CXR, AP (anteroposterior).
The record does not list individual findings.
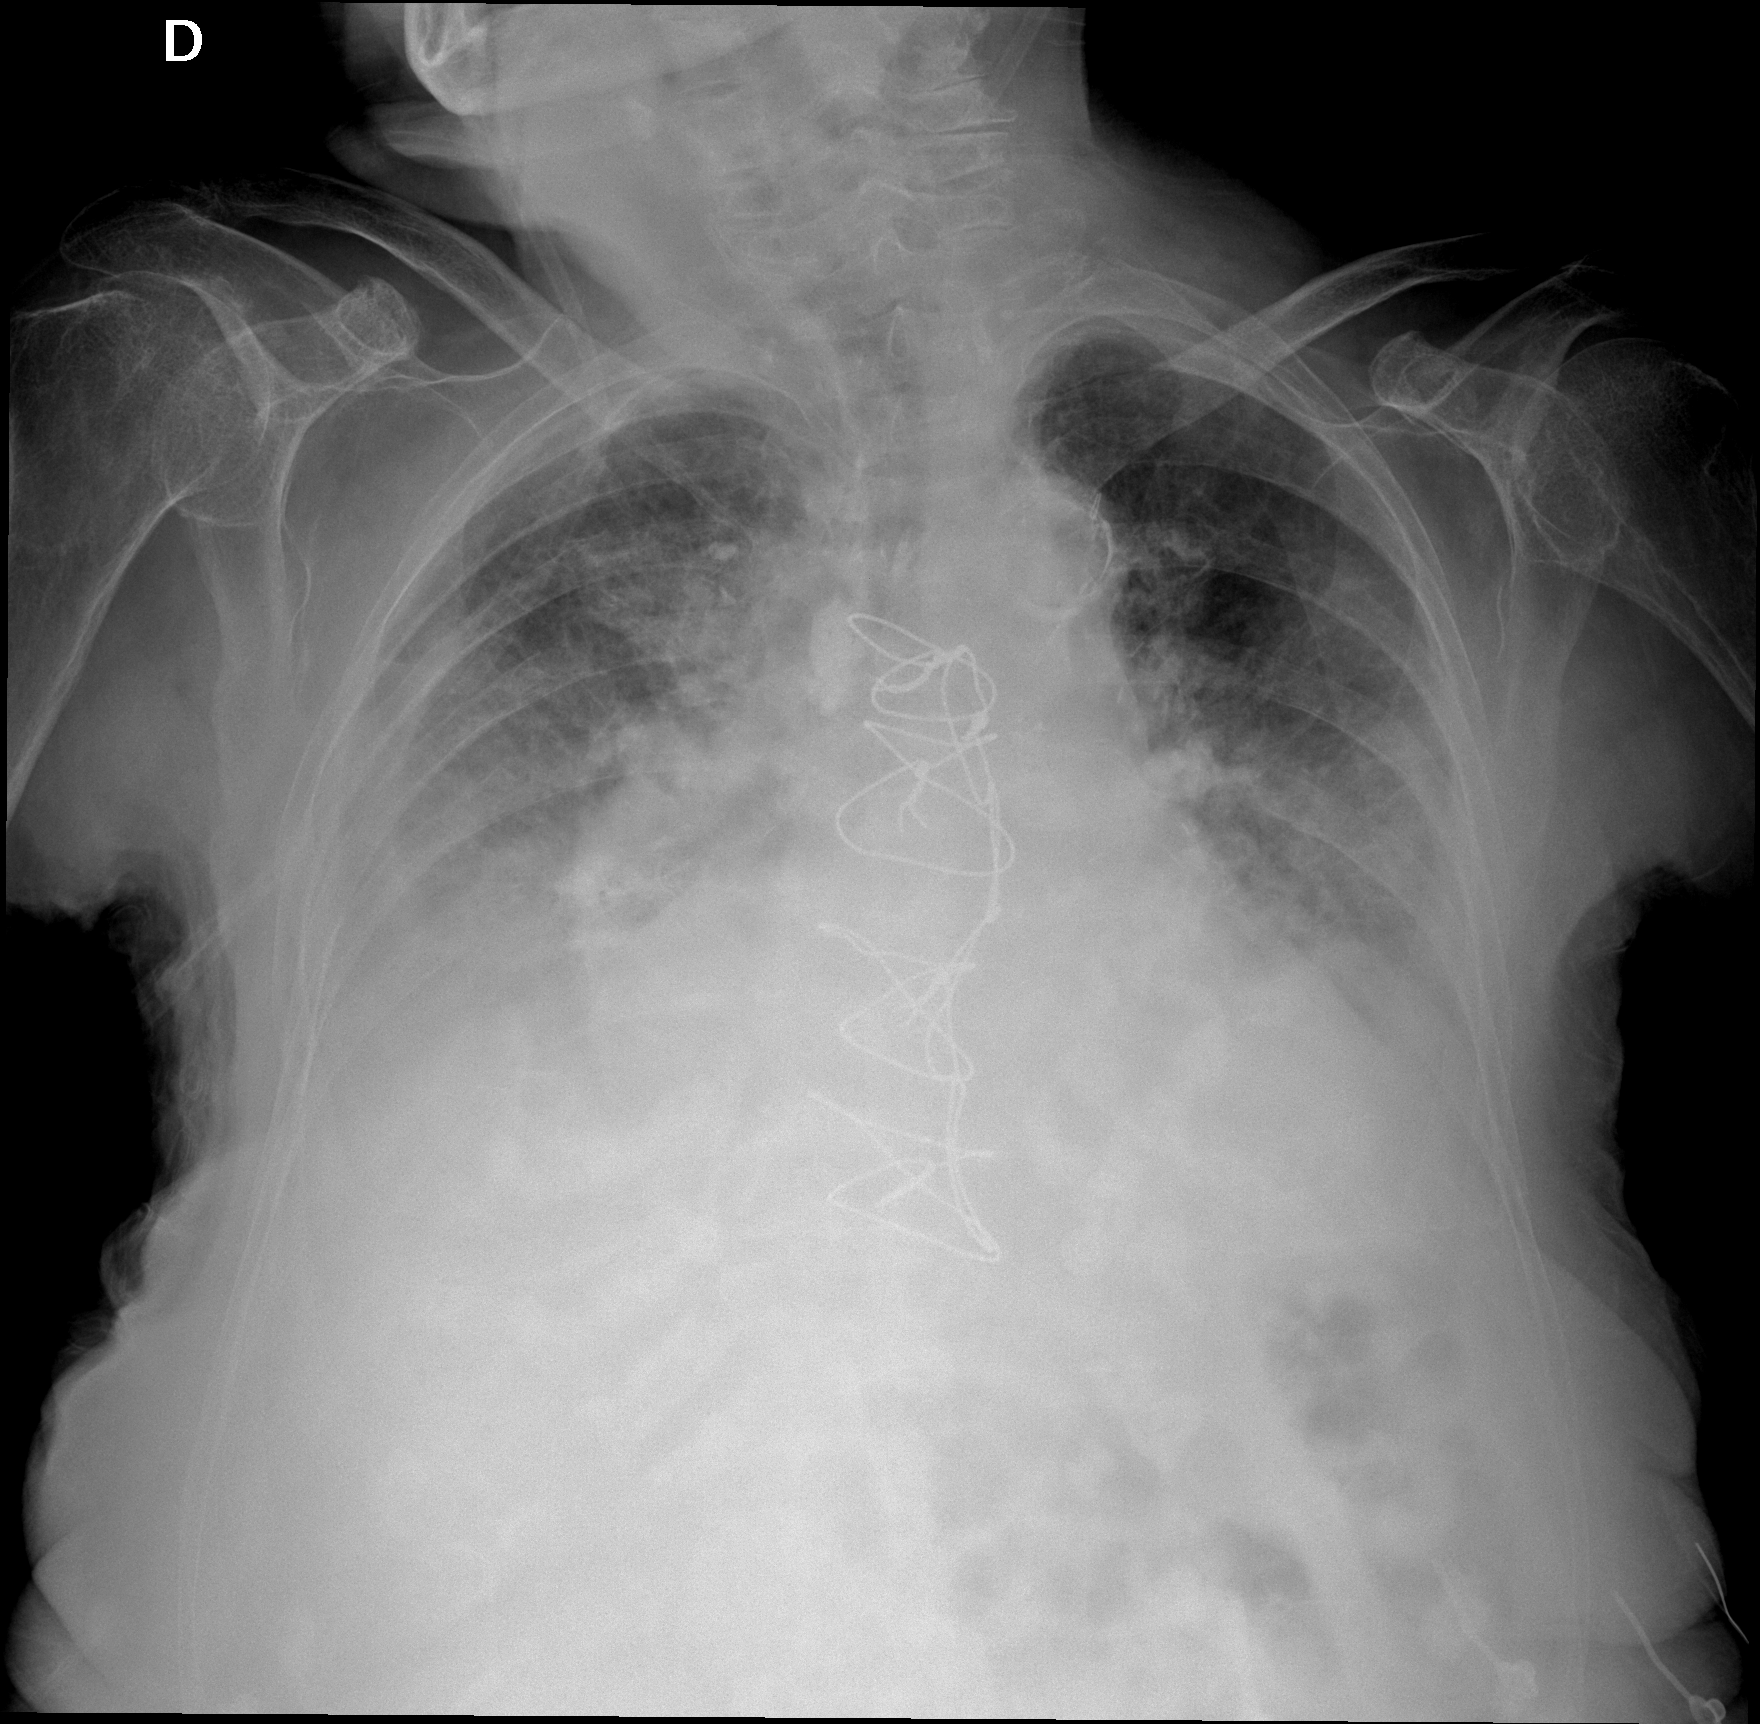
SARS-CoV-2 swab result: negative
Finding label: radiological finding recorded